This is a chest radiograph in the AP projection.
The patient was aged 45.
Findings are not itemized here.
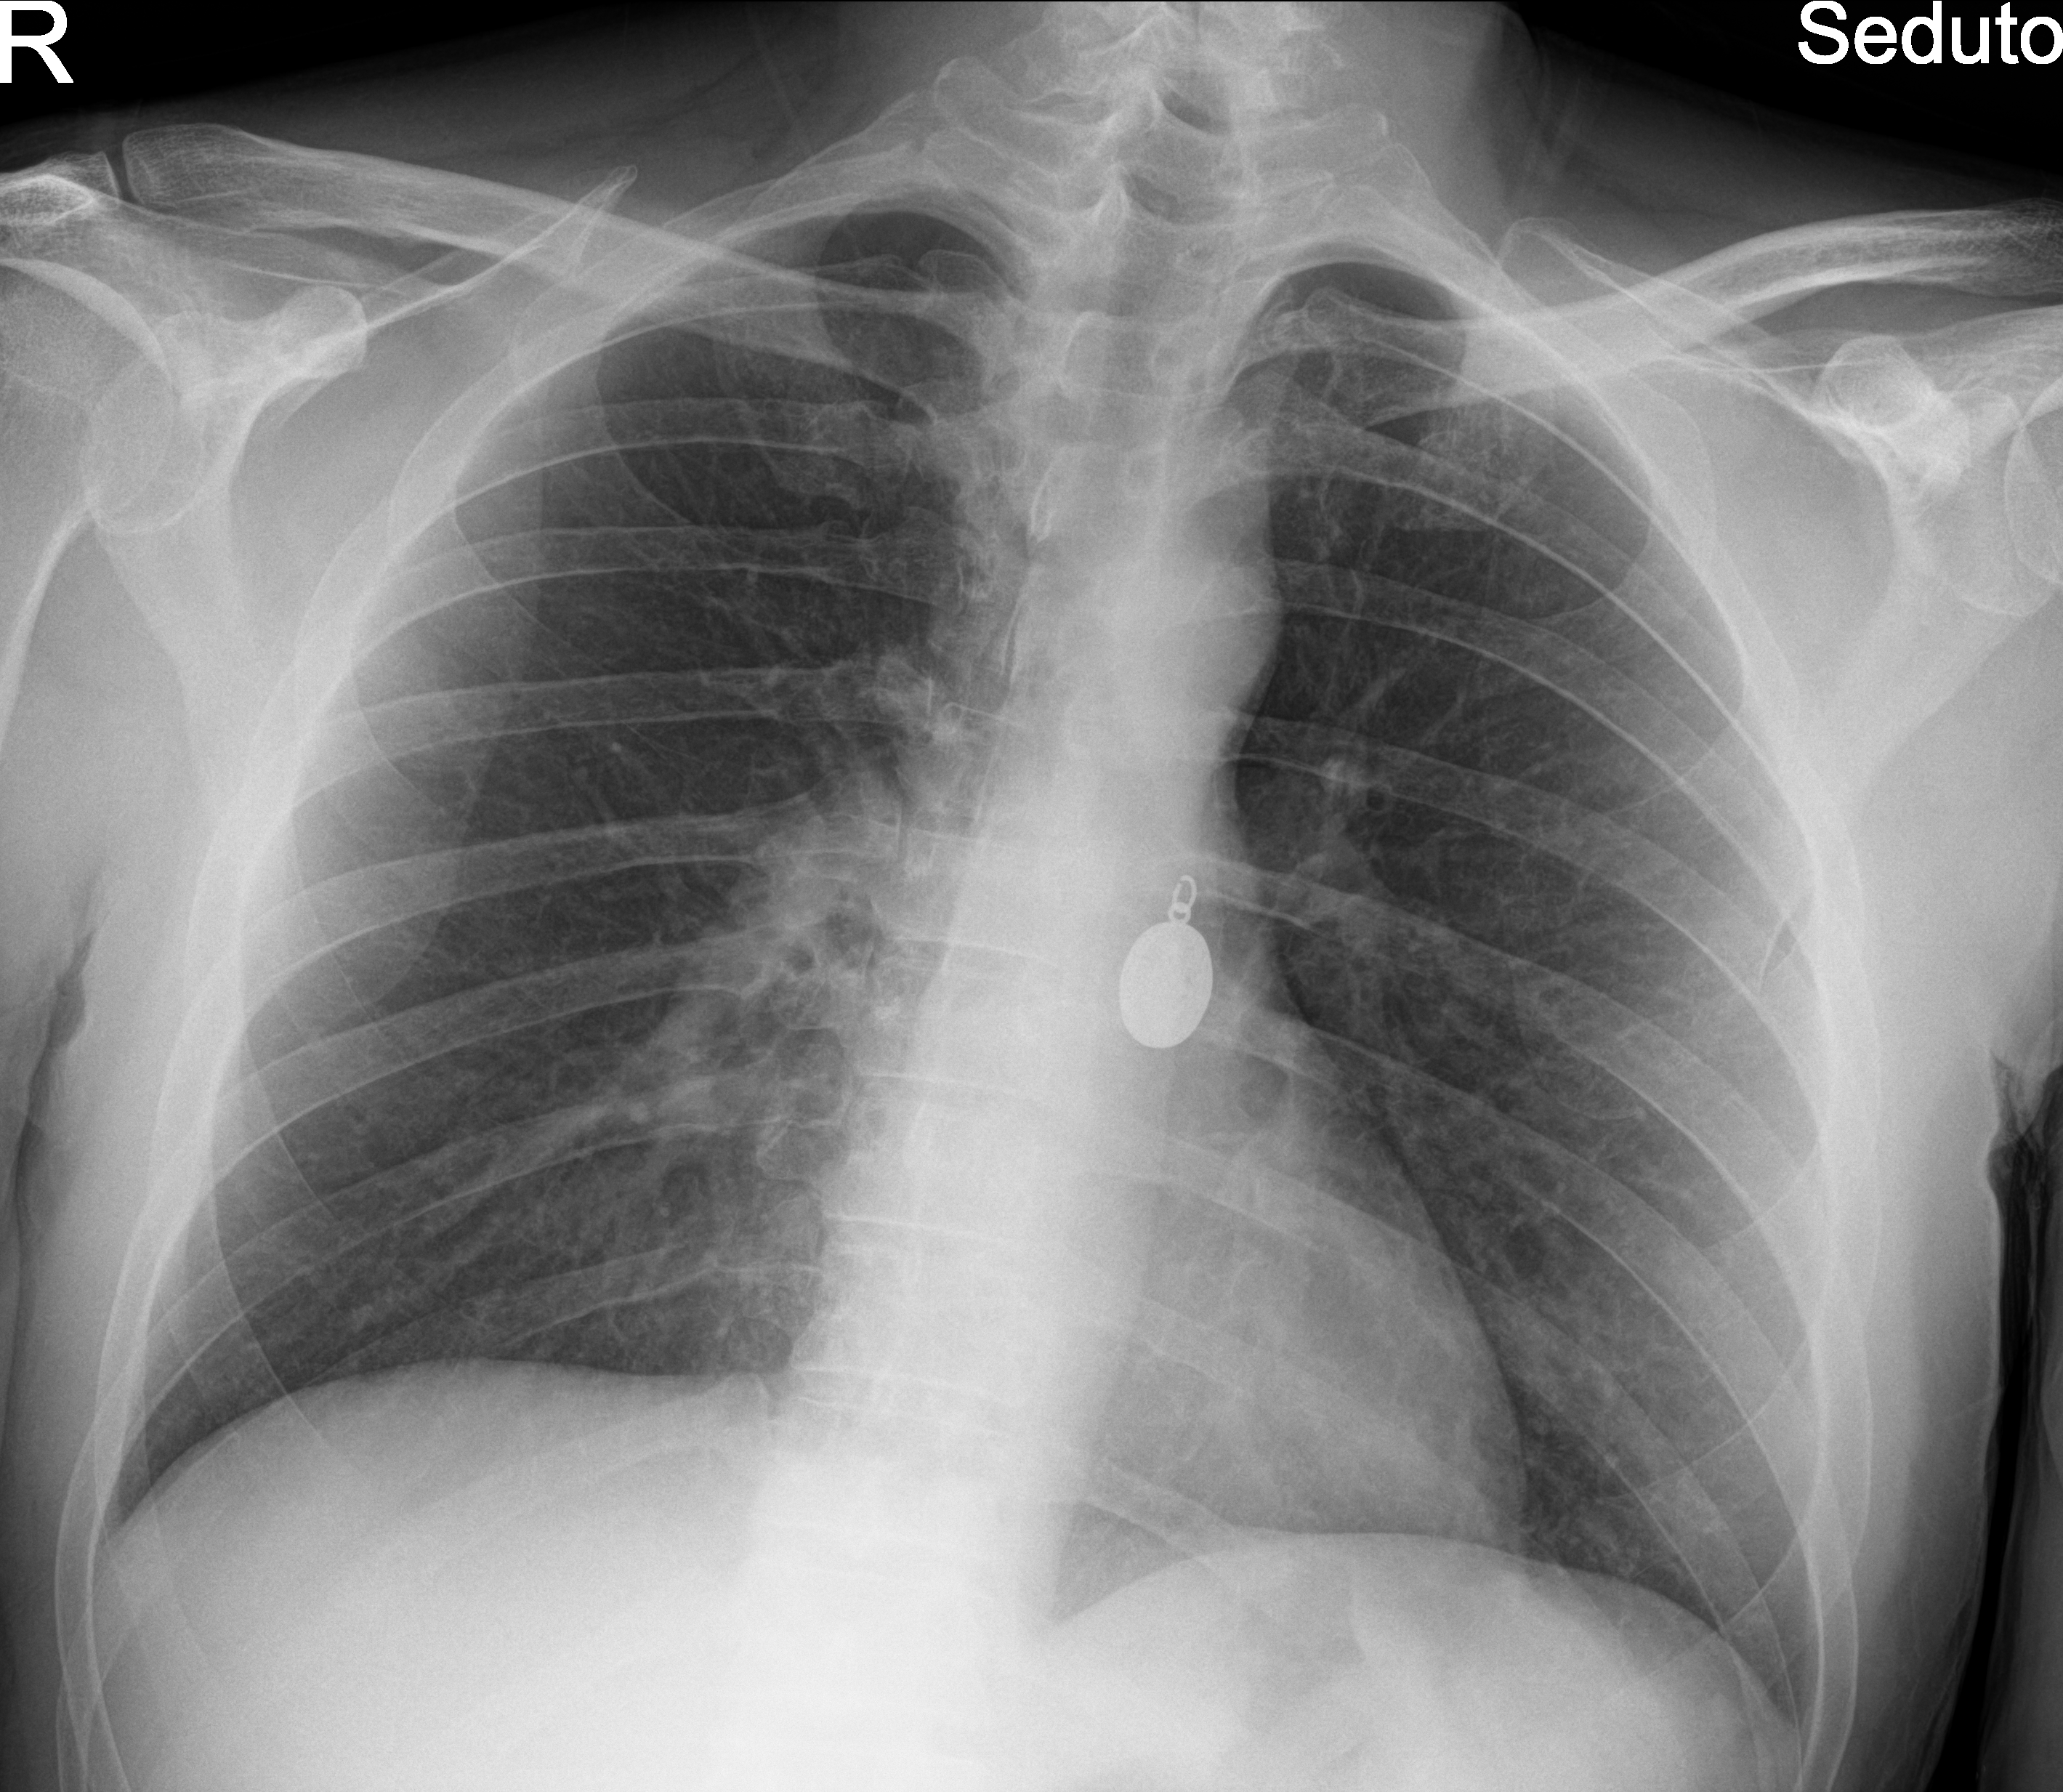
{"sex": "male", "covid19_swab": "negative"}